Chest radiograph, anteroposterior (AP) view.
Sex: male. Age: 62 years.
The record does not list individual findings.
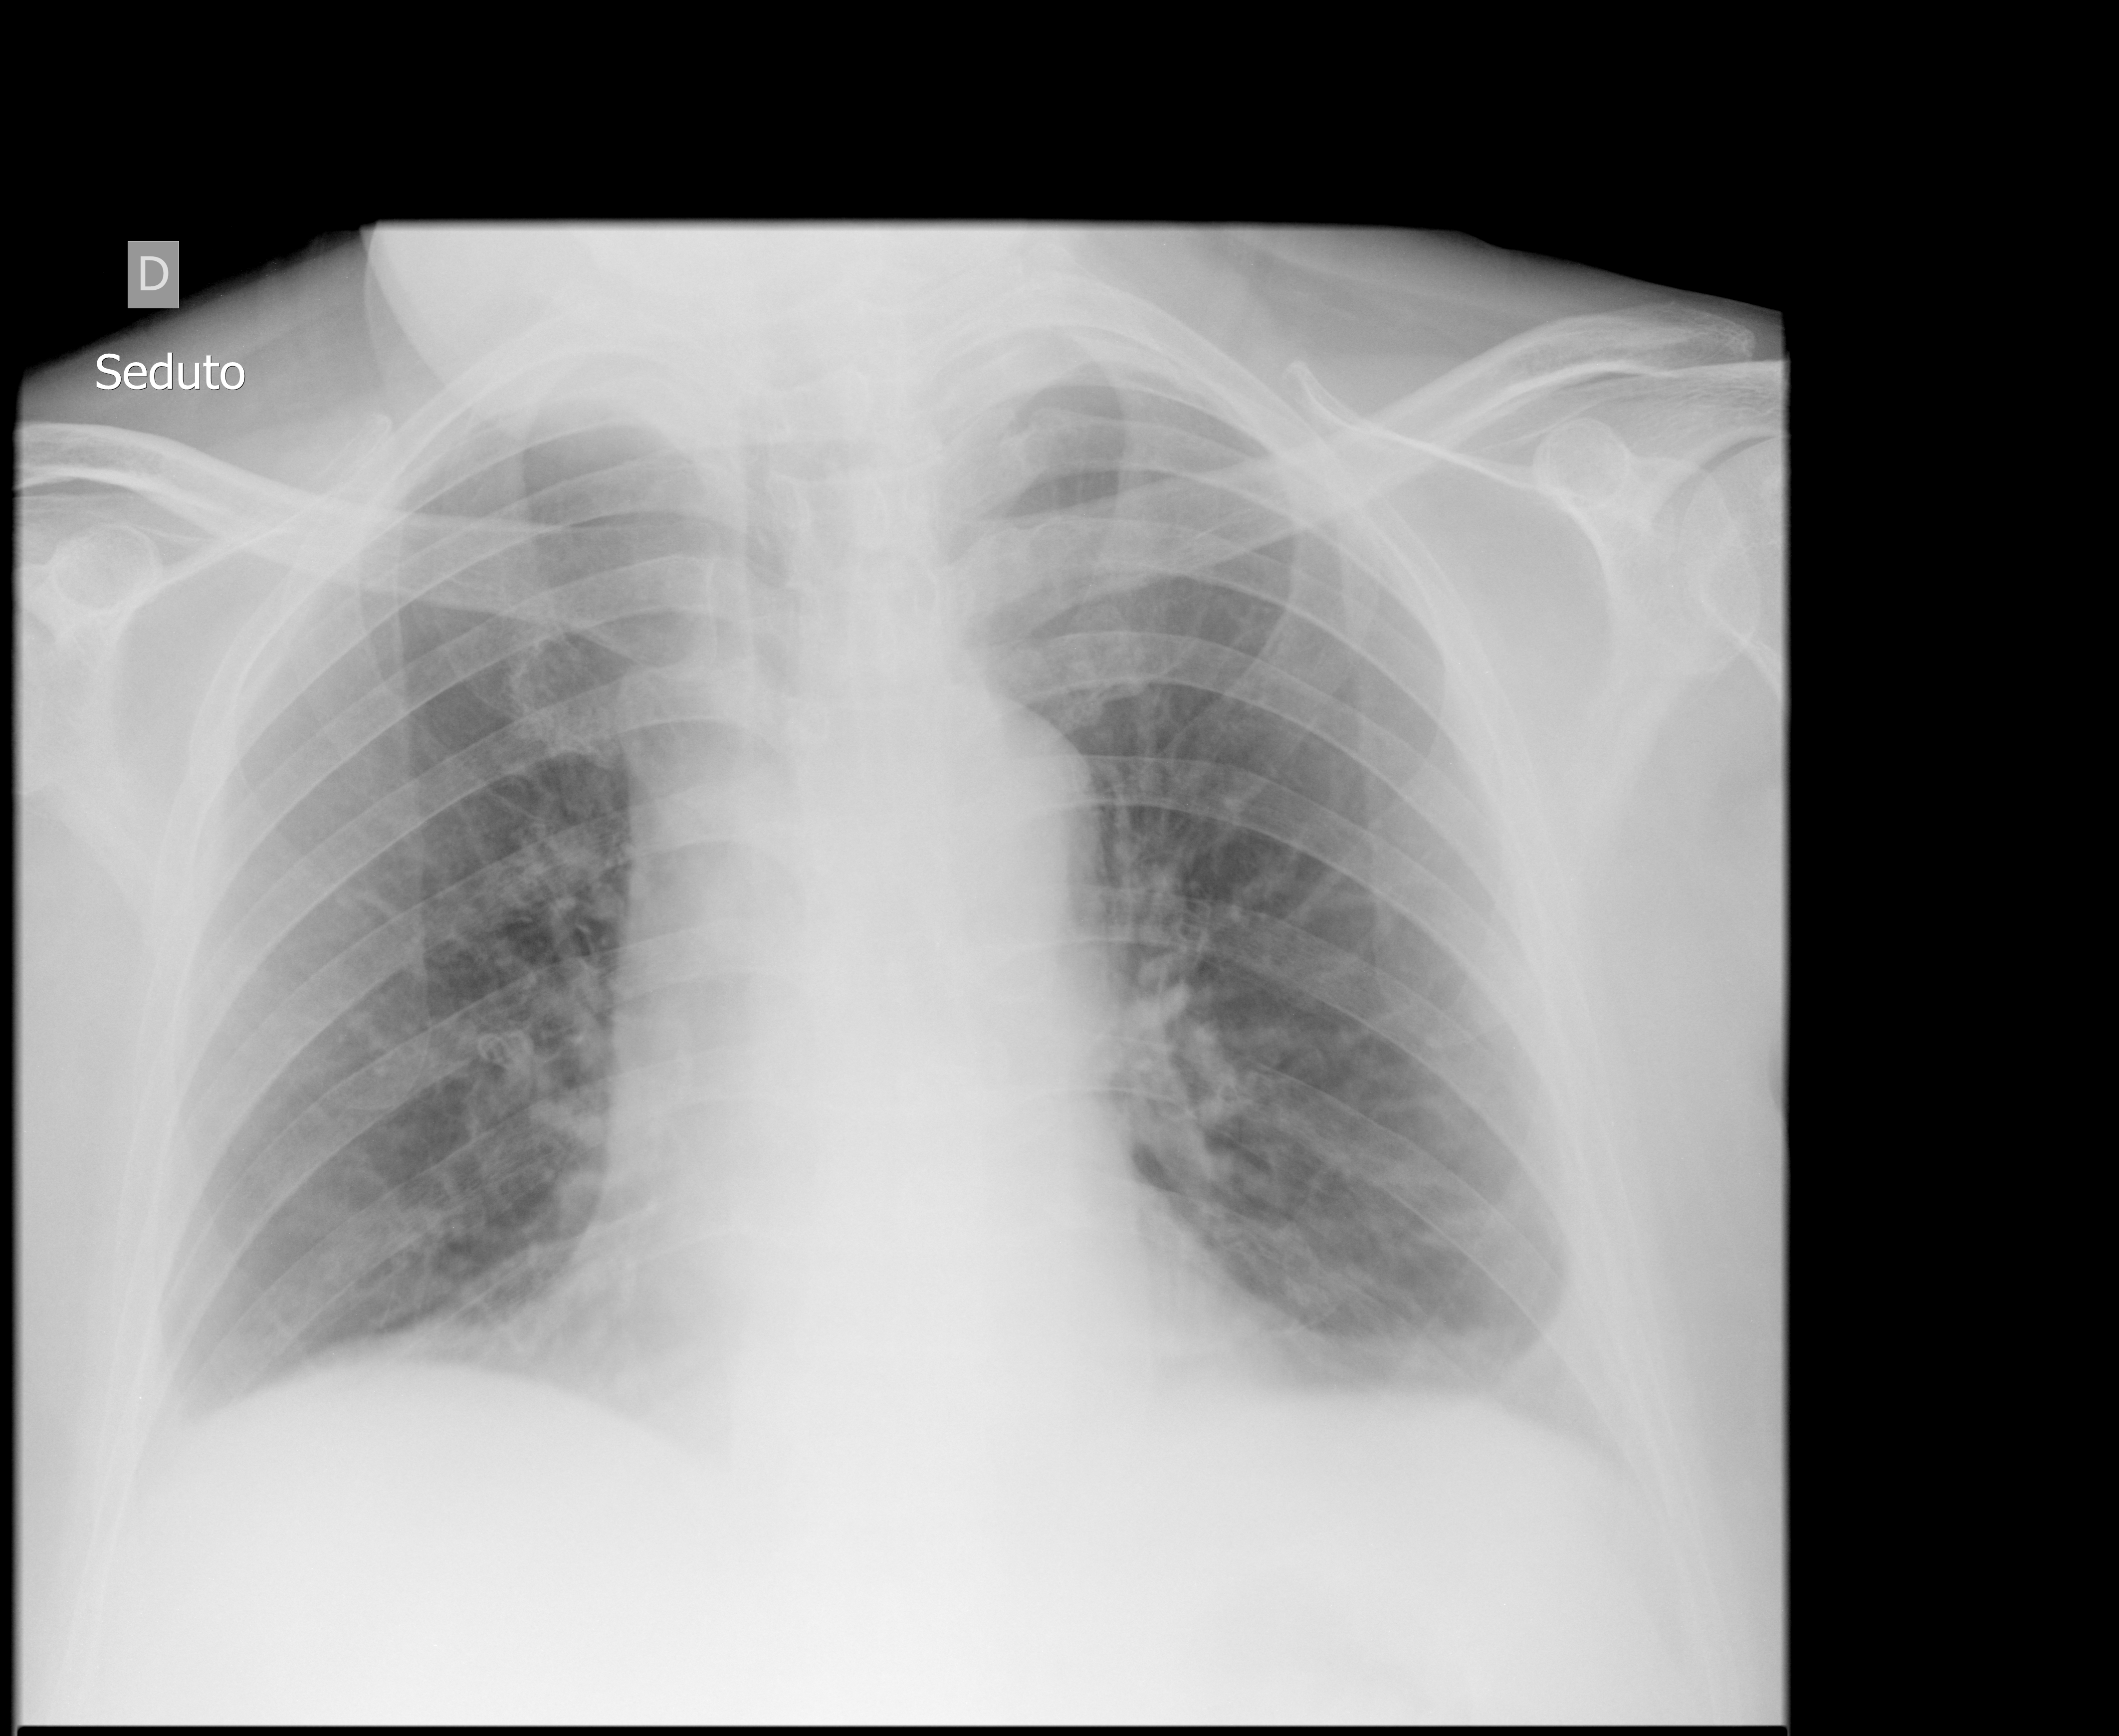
COVID-19 swab result:
Negative.